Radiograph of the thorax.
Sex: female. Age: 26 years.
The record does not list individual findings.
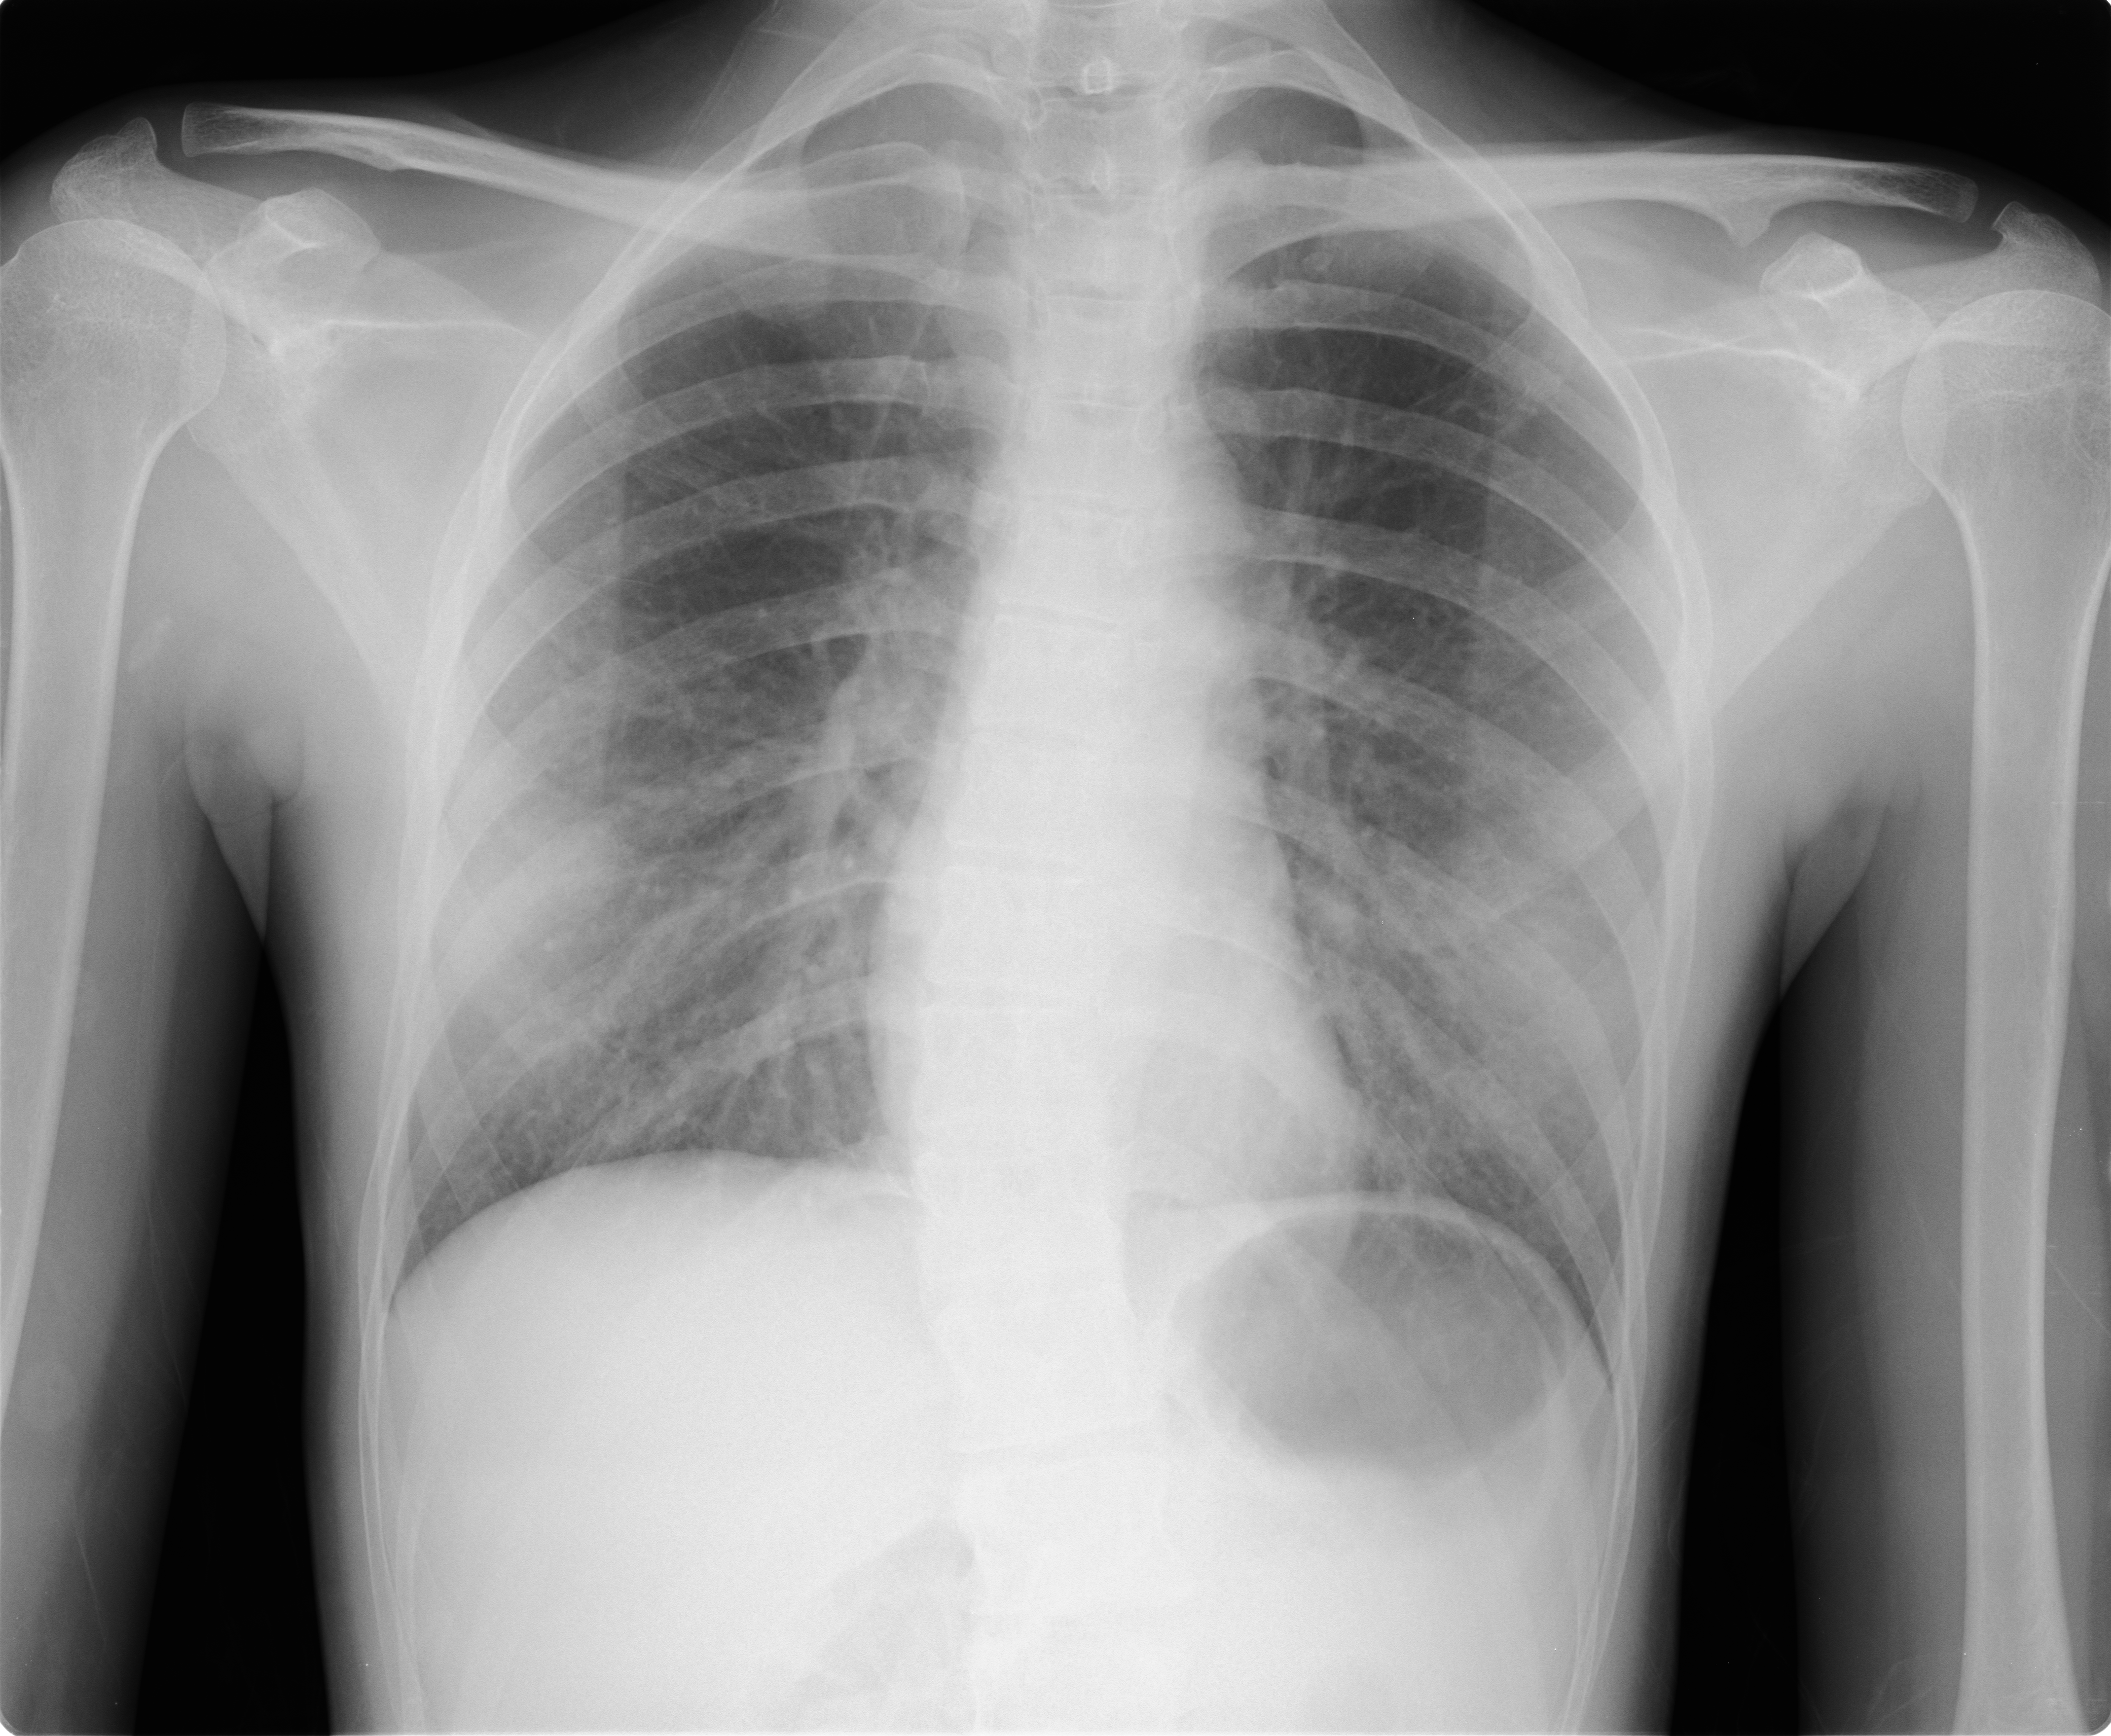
COVID-19 swab result:
Positive.
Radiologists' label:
Abnormal finding present.